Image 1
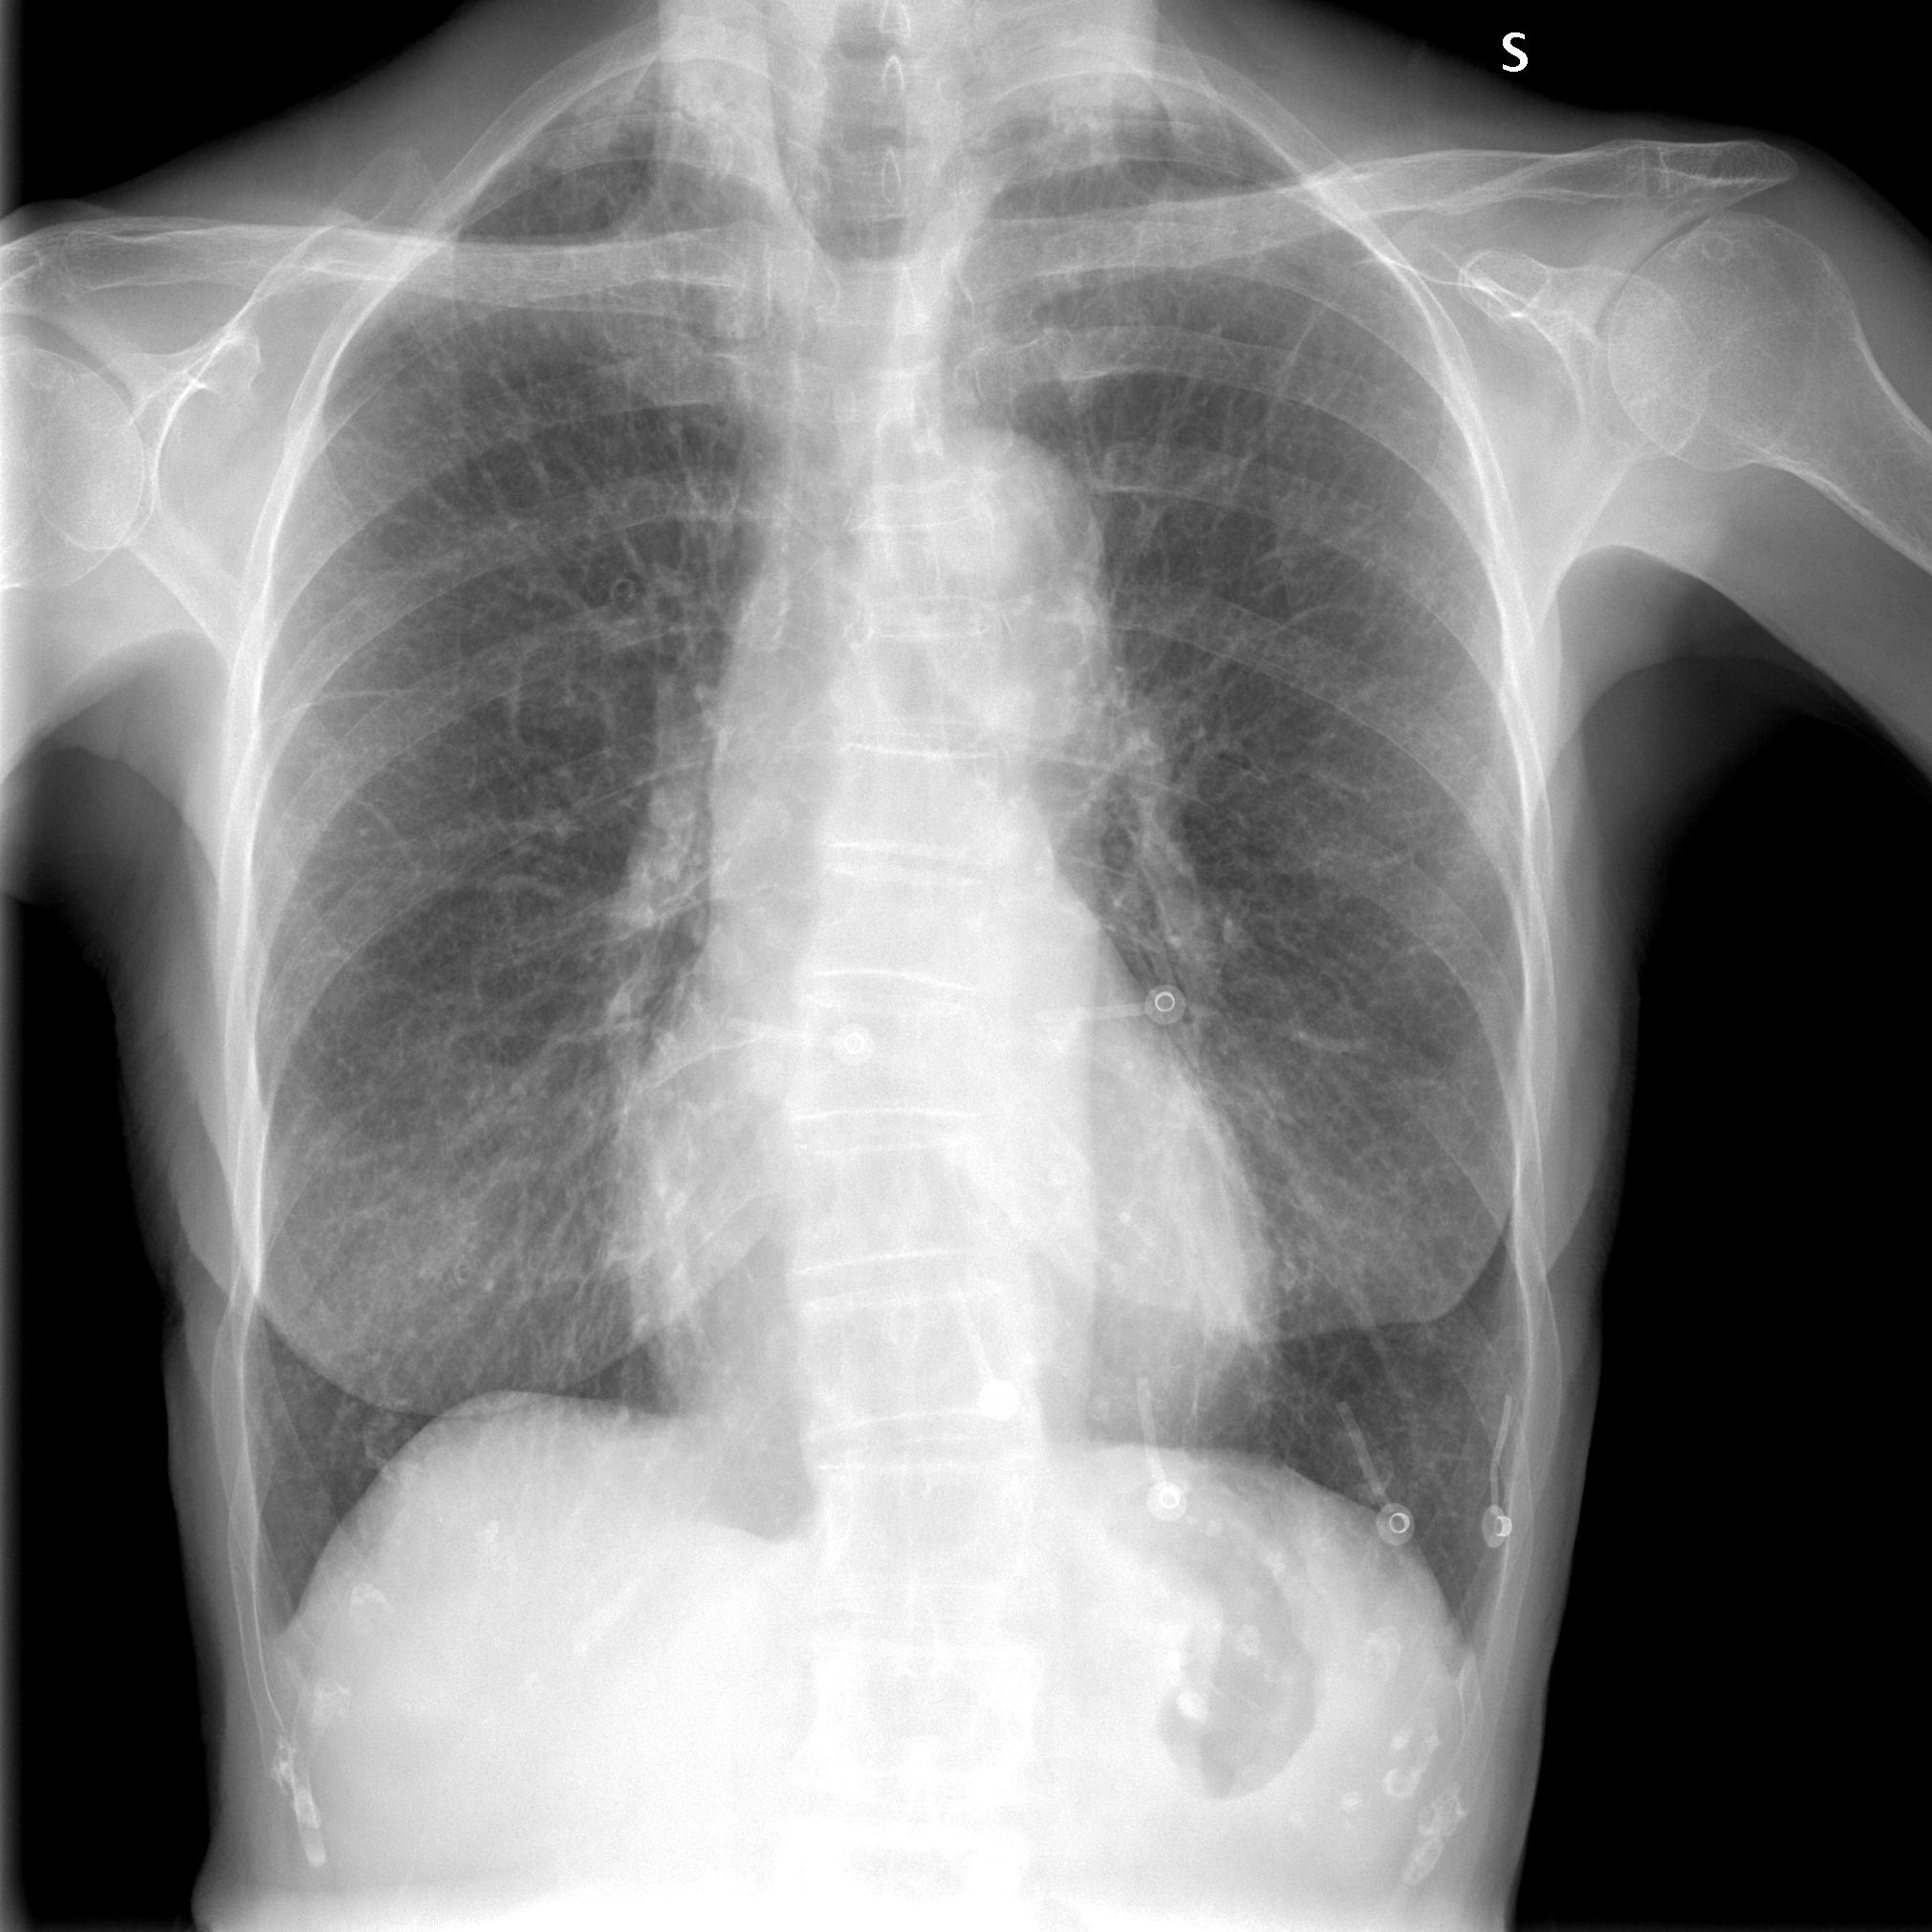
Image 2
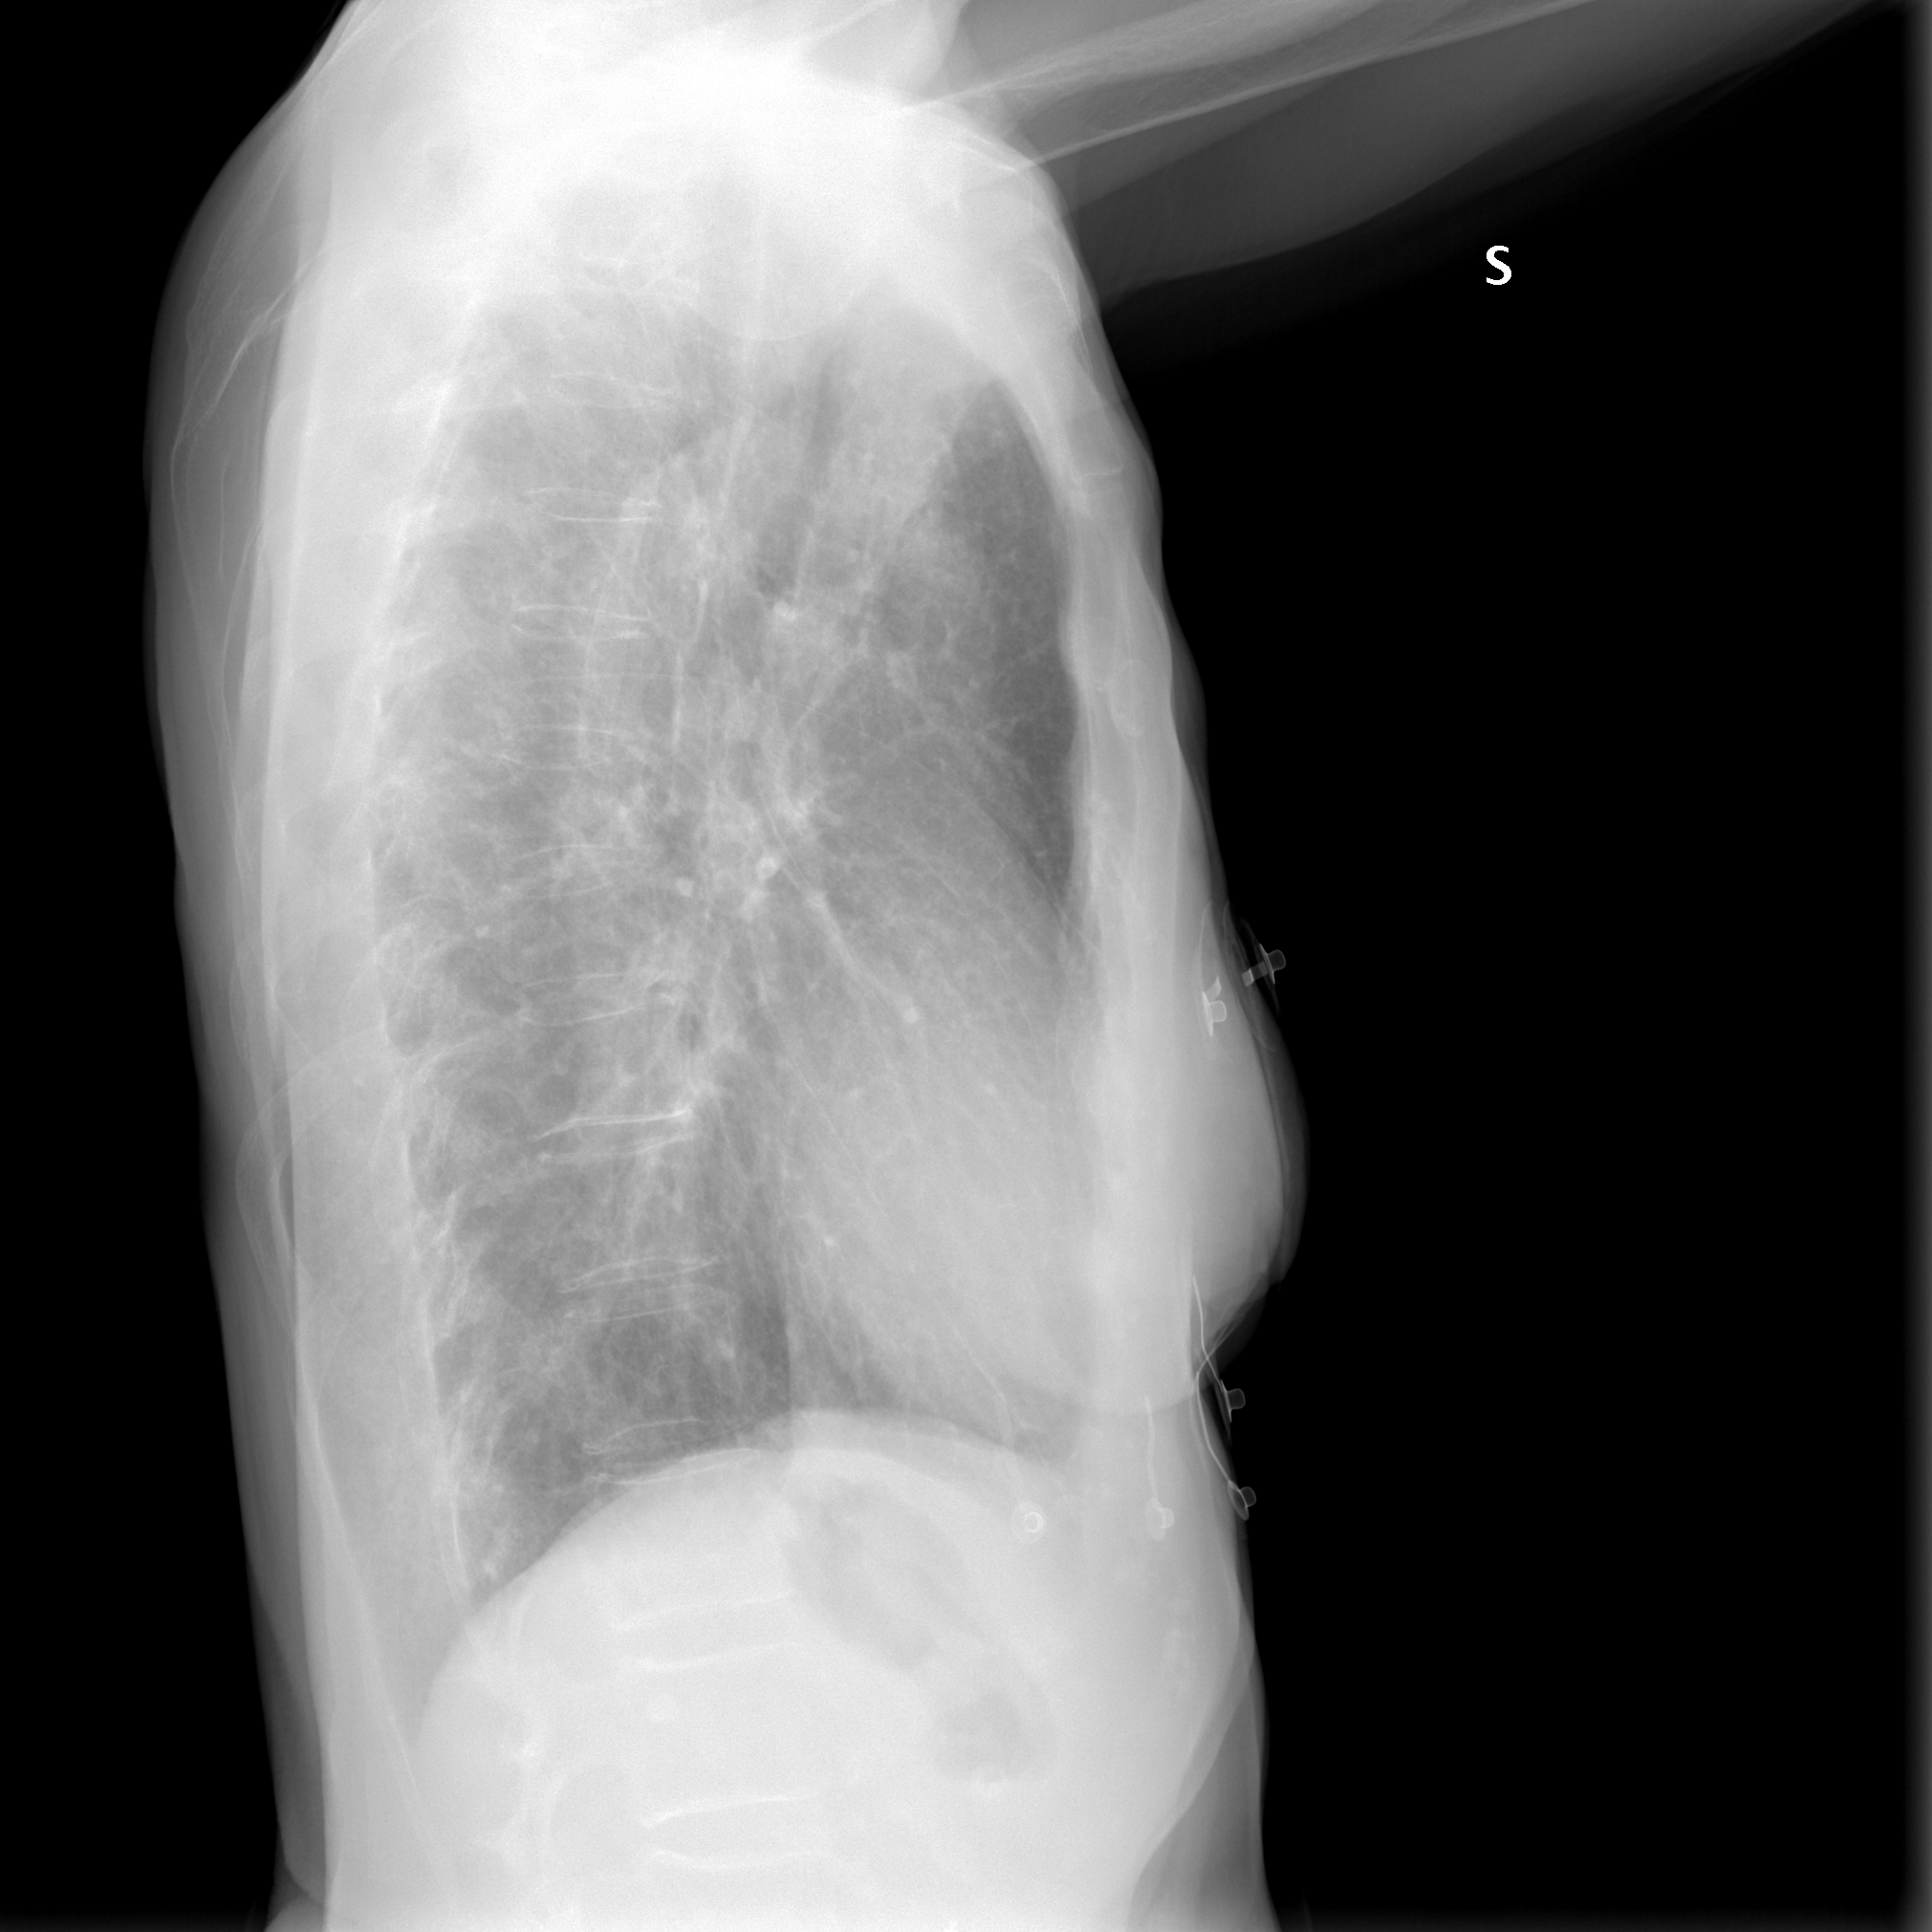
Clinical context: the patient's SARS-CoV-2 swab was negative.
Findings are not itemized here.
Chest radiographs from one examination: PA (Image 1), lateral (Image 2).
The examination was labelled as showing no apparent lung abnormality.